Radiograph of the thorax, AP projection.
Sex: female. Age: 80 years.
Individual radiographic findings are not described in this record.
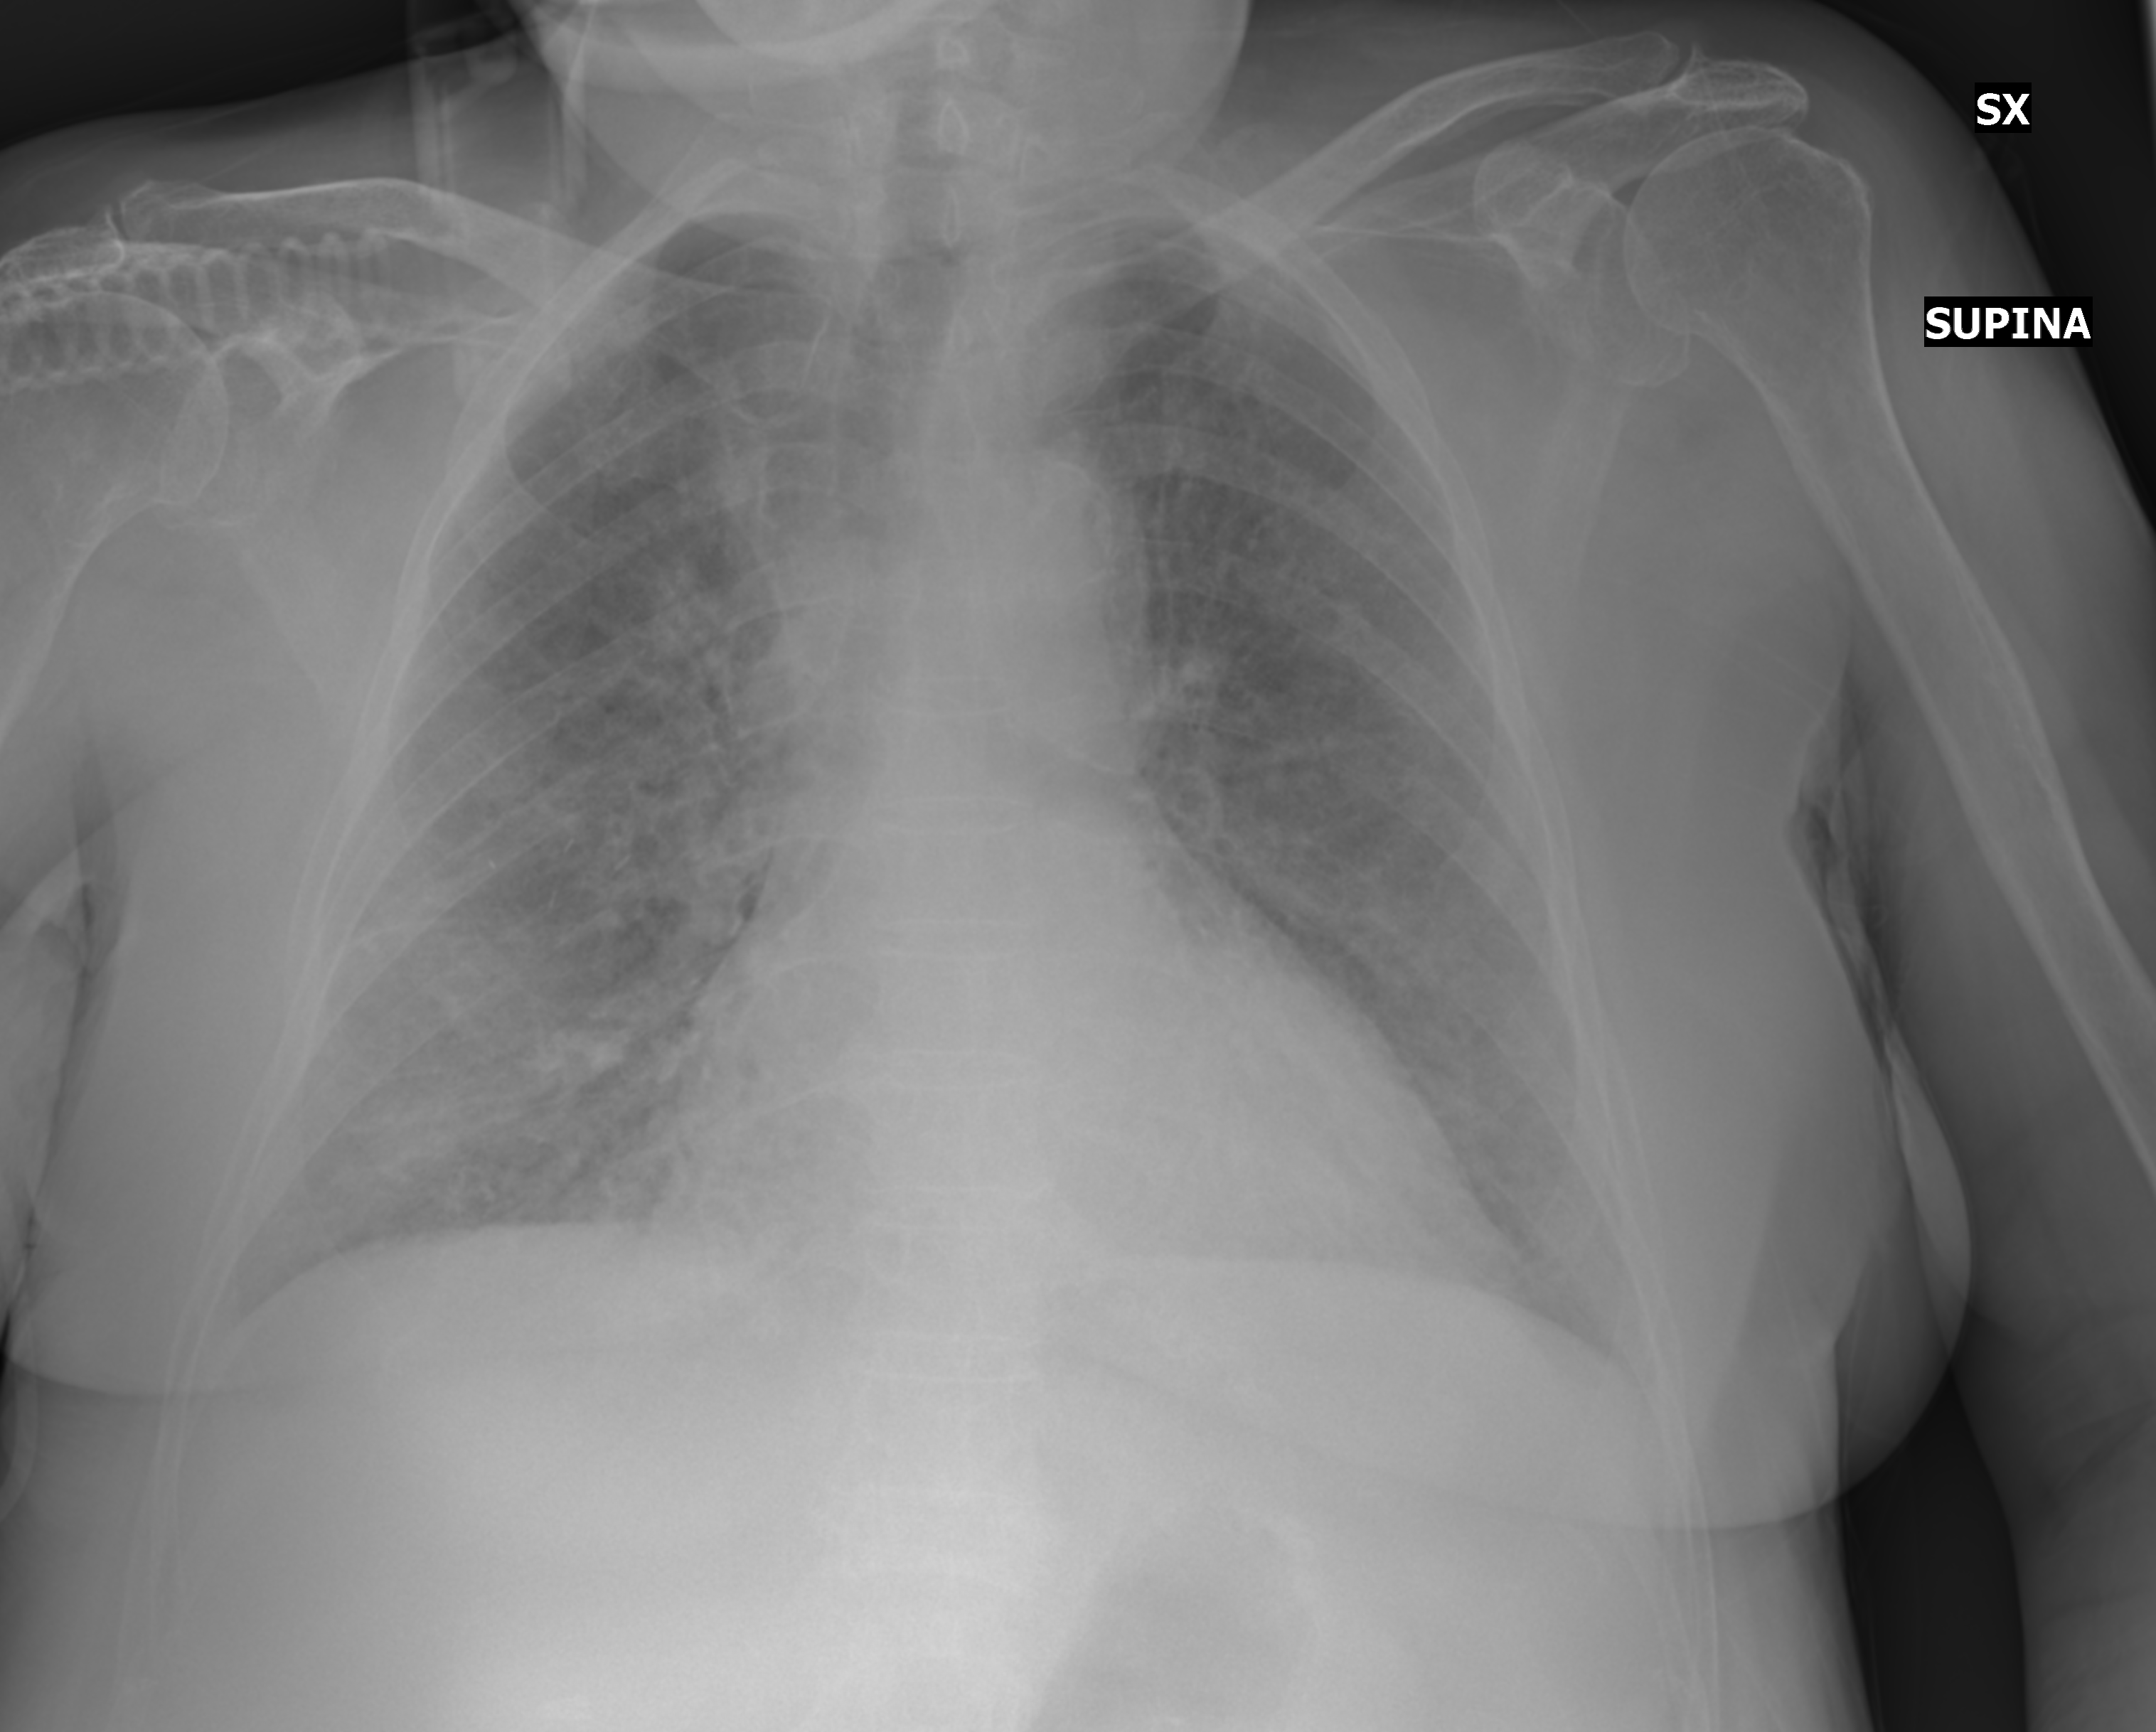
The nasopharyngeal swab was positive for SARS-CoV-2.